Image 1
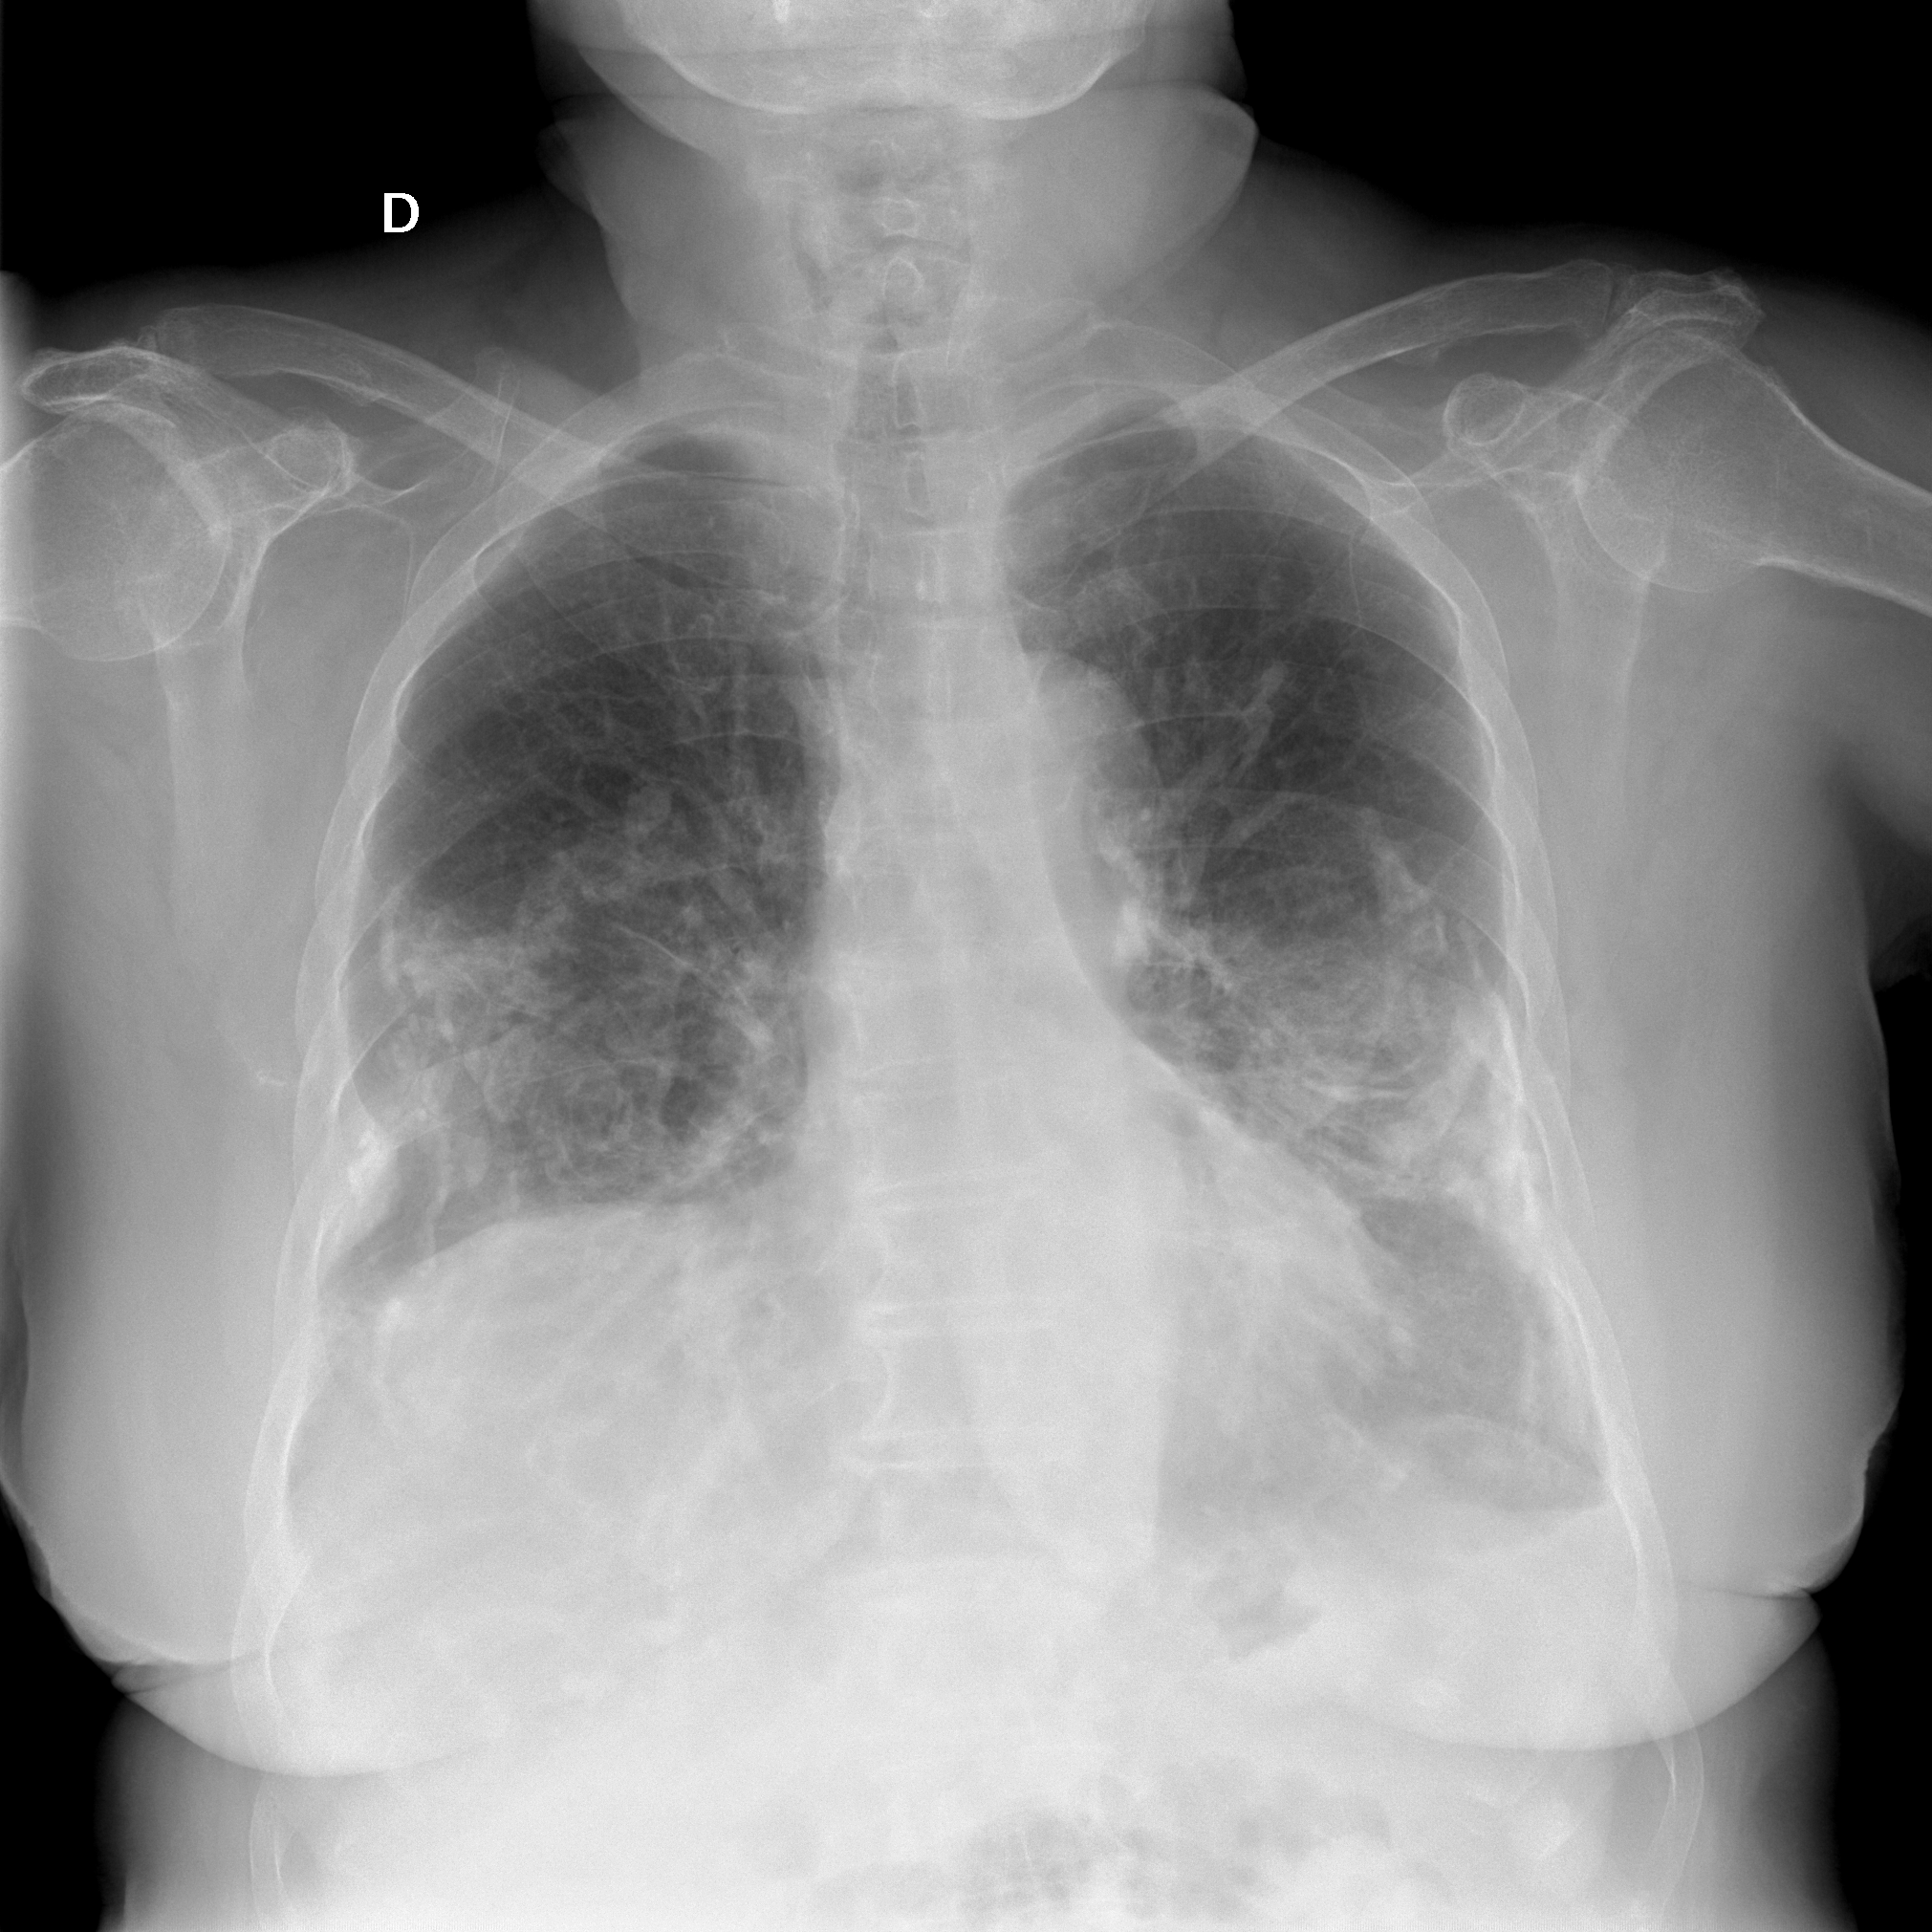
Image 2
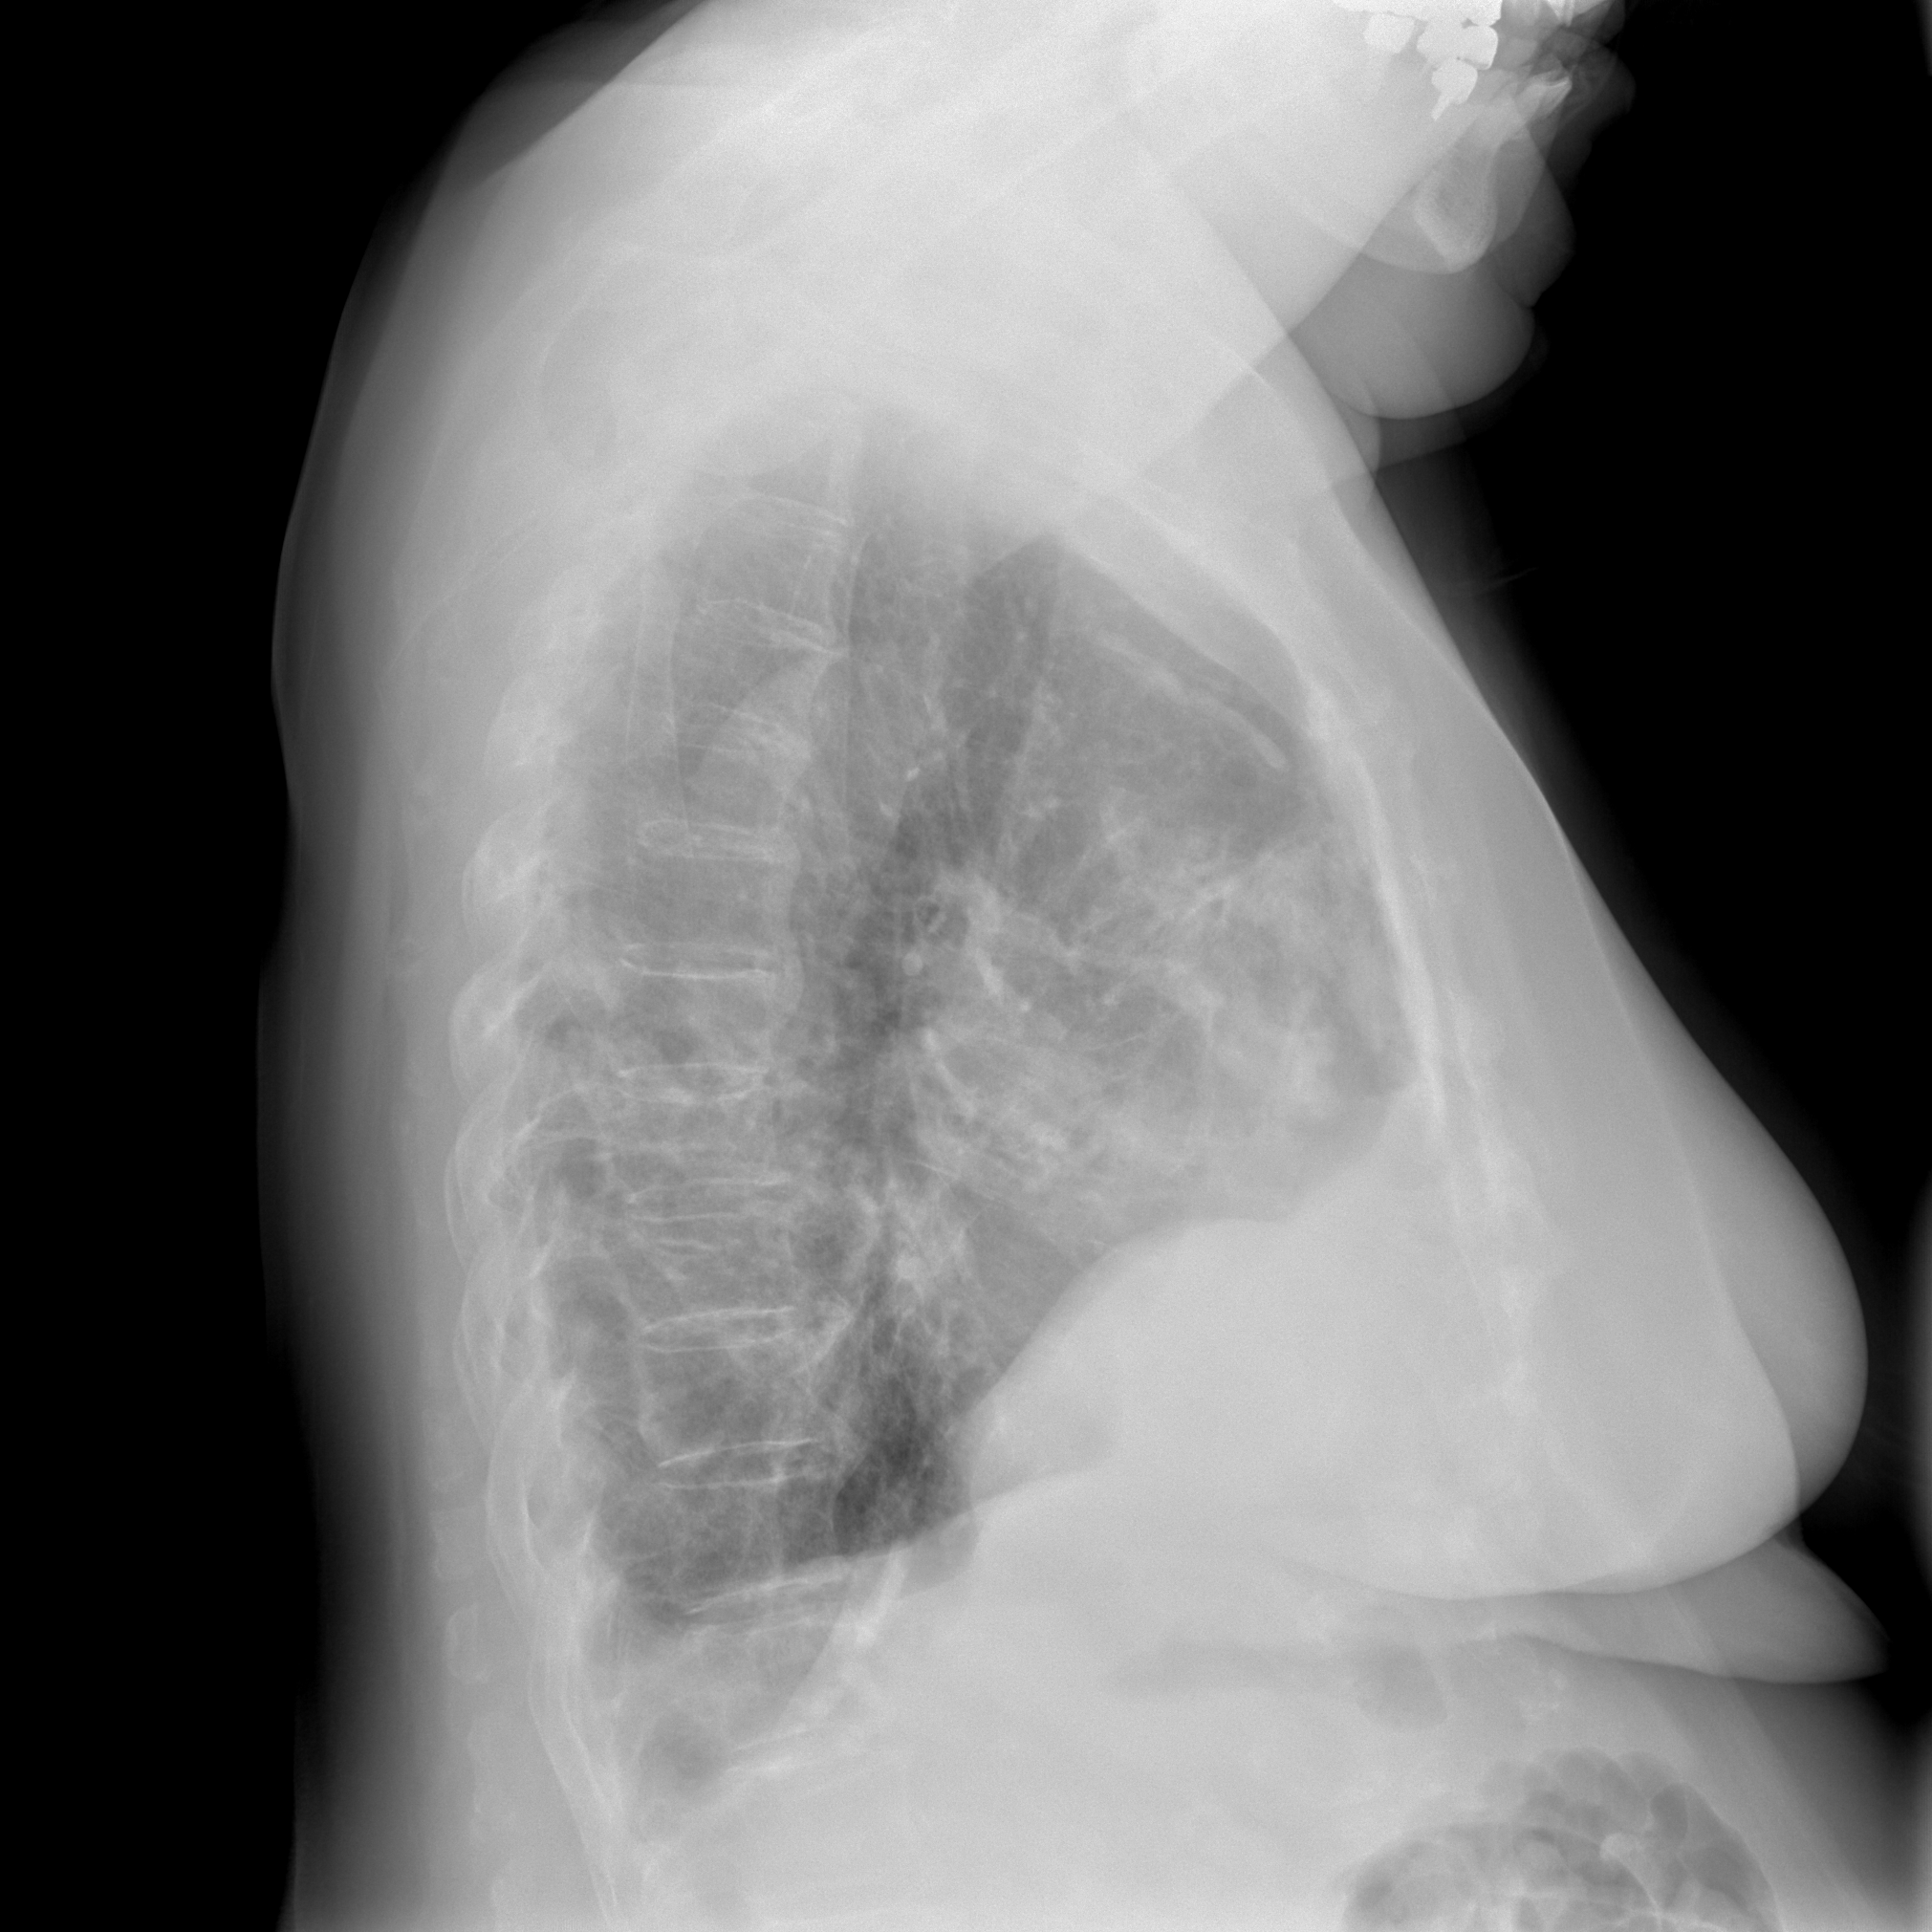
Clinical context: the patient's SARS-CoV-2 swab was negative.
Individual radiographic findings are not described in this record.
Two chest films of the same patient: lateral (Image 2).
An abnormal finding was recorded.